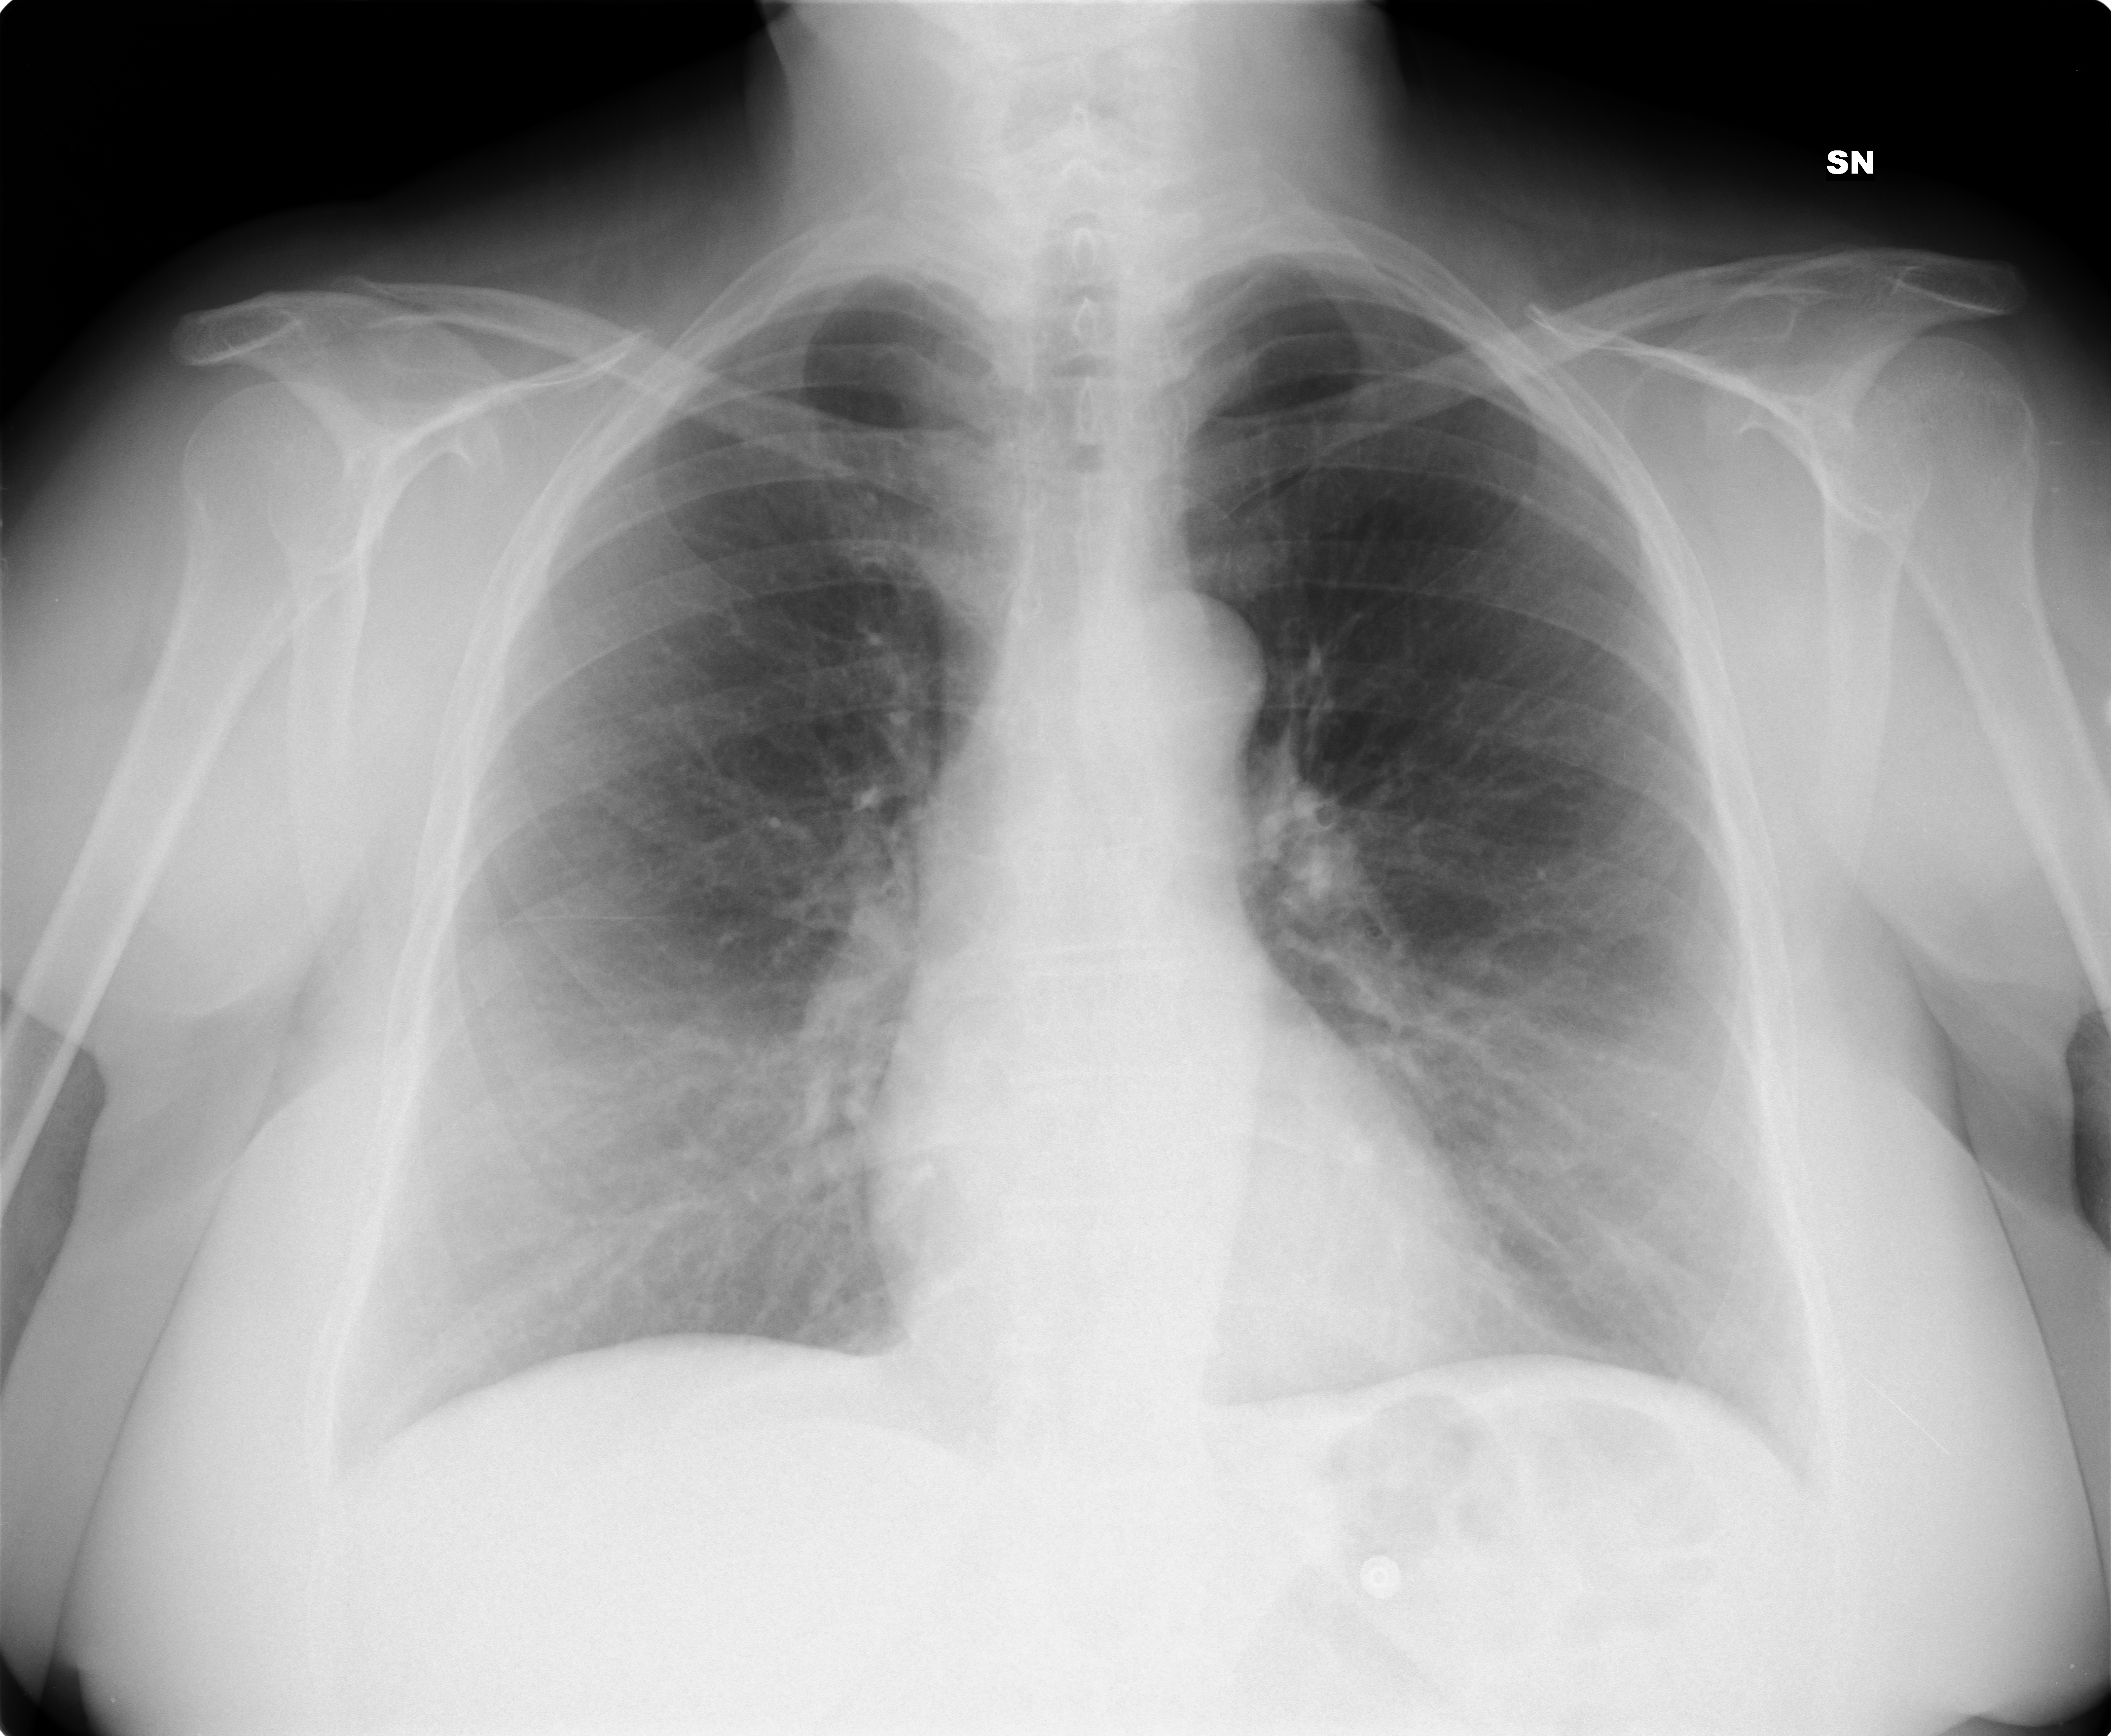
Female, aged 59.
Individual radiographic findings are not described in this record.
Radiograph of the thorax.
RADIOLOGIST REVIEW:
No apparent lung finding recorded.
LABORATORY (SARS-CoV-2, nasopharyngeal swab):
Negative (virus not detected).